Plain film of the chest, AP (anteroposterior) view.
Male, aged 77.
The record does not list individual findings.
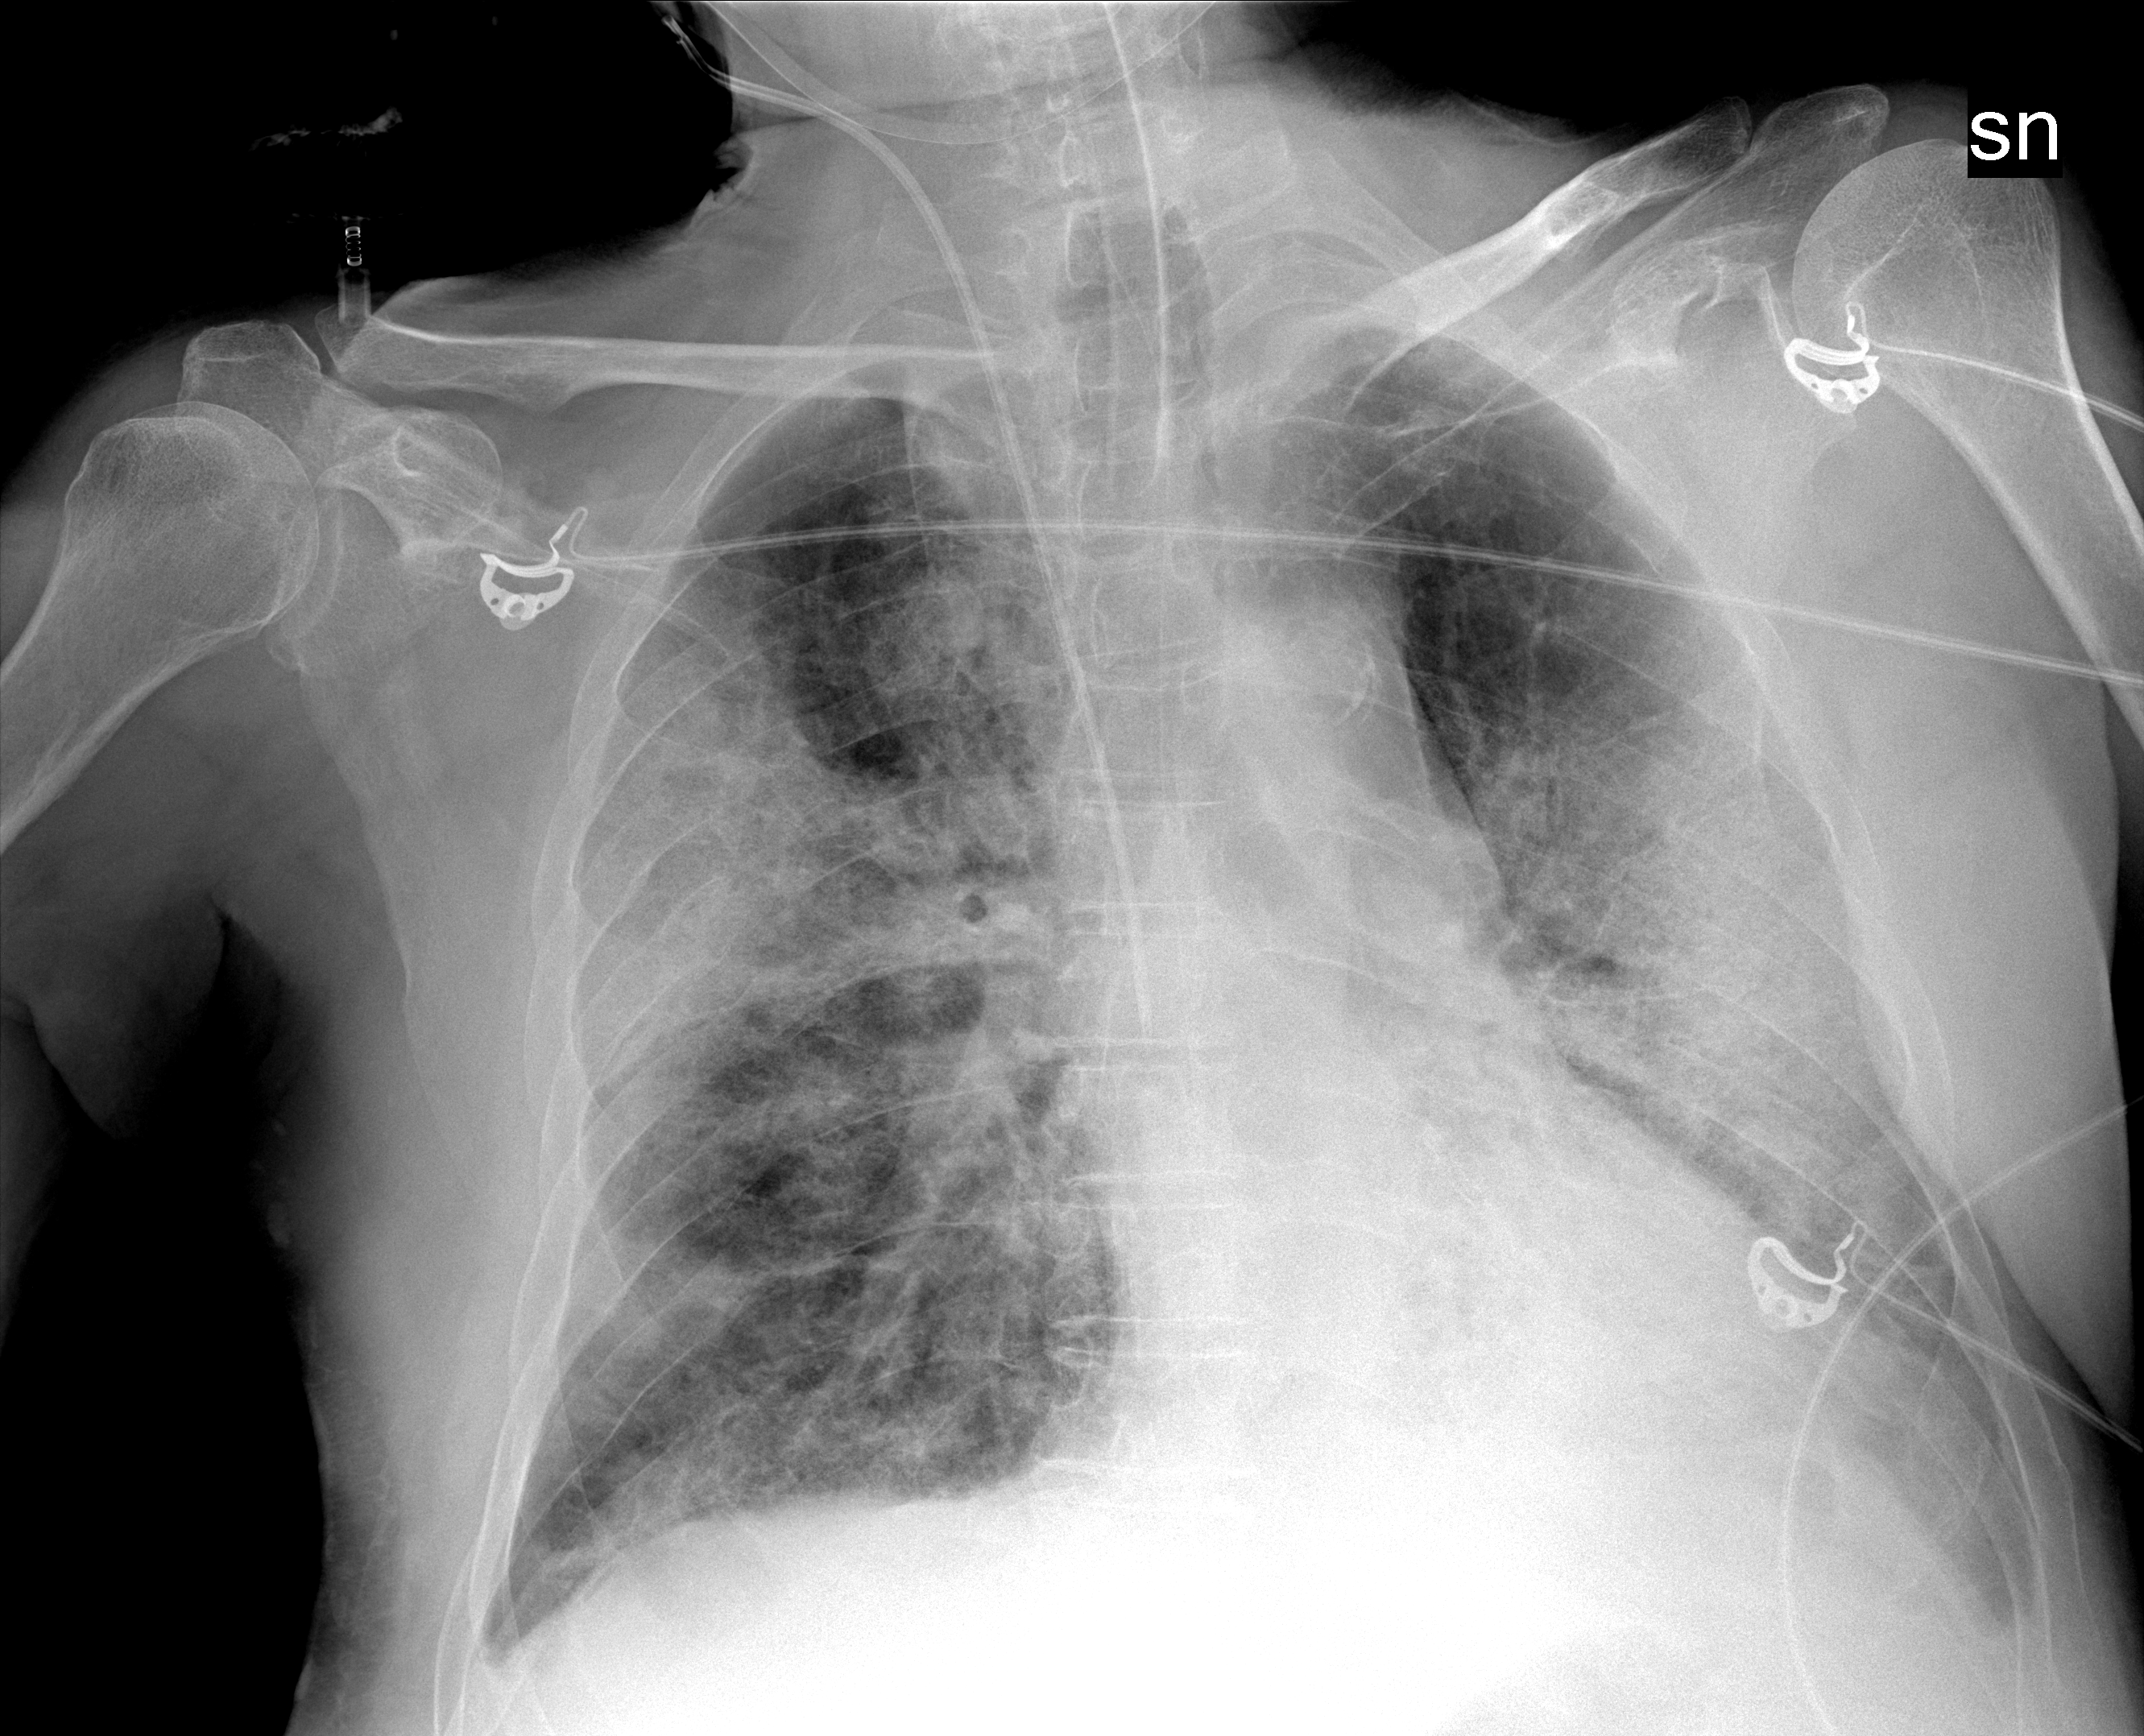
Laboratory testing of a nasopharyngeal swab was positive for SARS-CoV-2.
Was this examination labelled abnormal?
Yes. Radiologists recorded an abnormal finding.